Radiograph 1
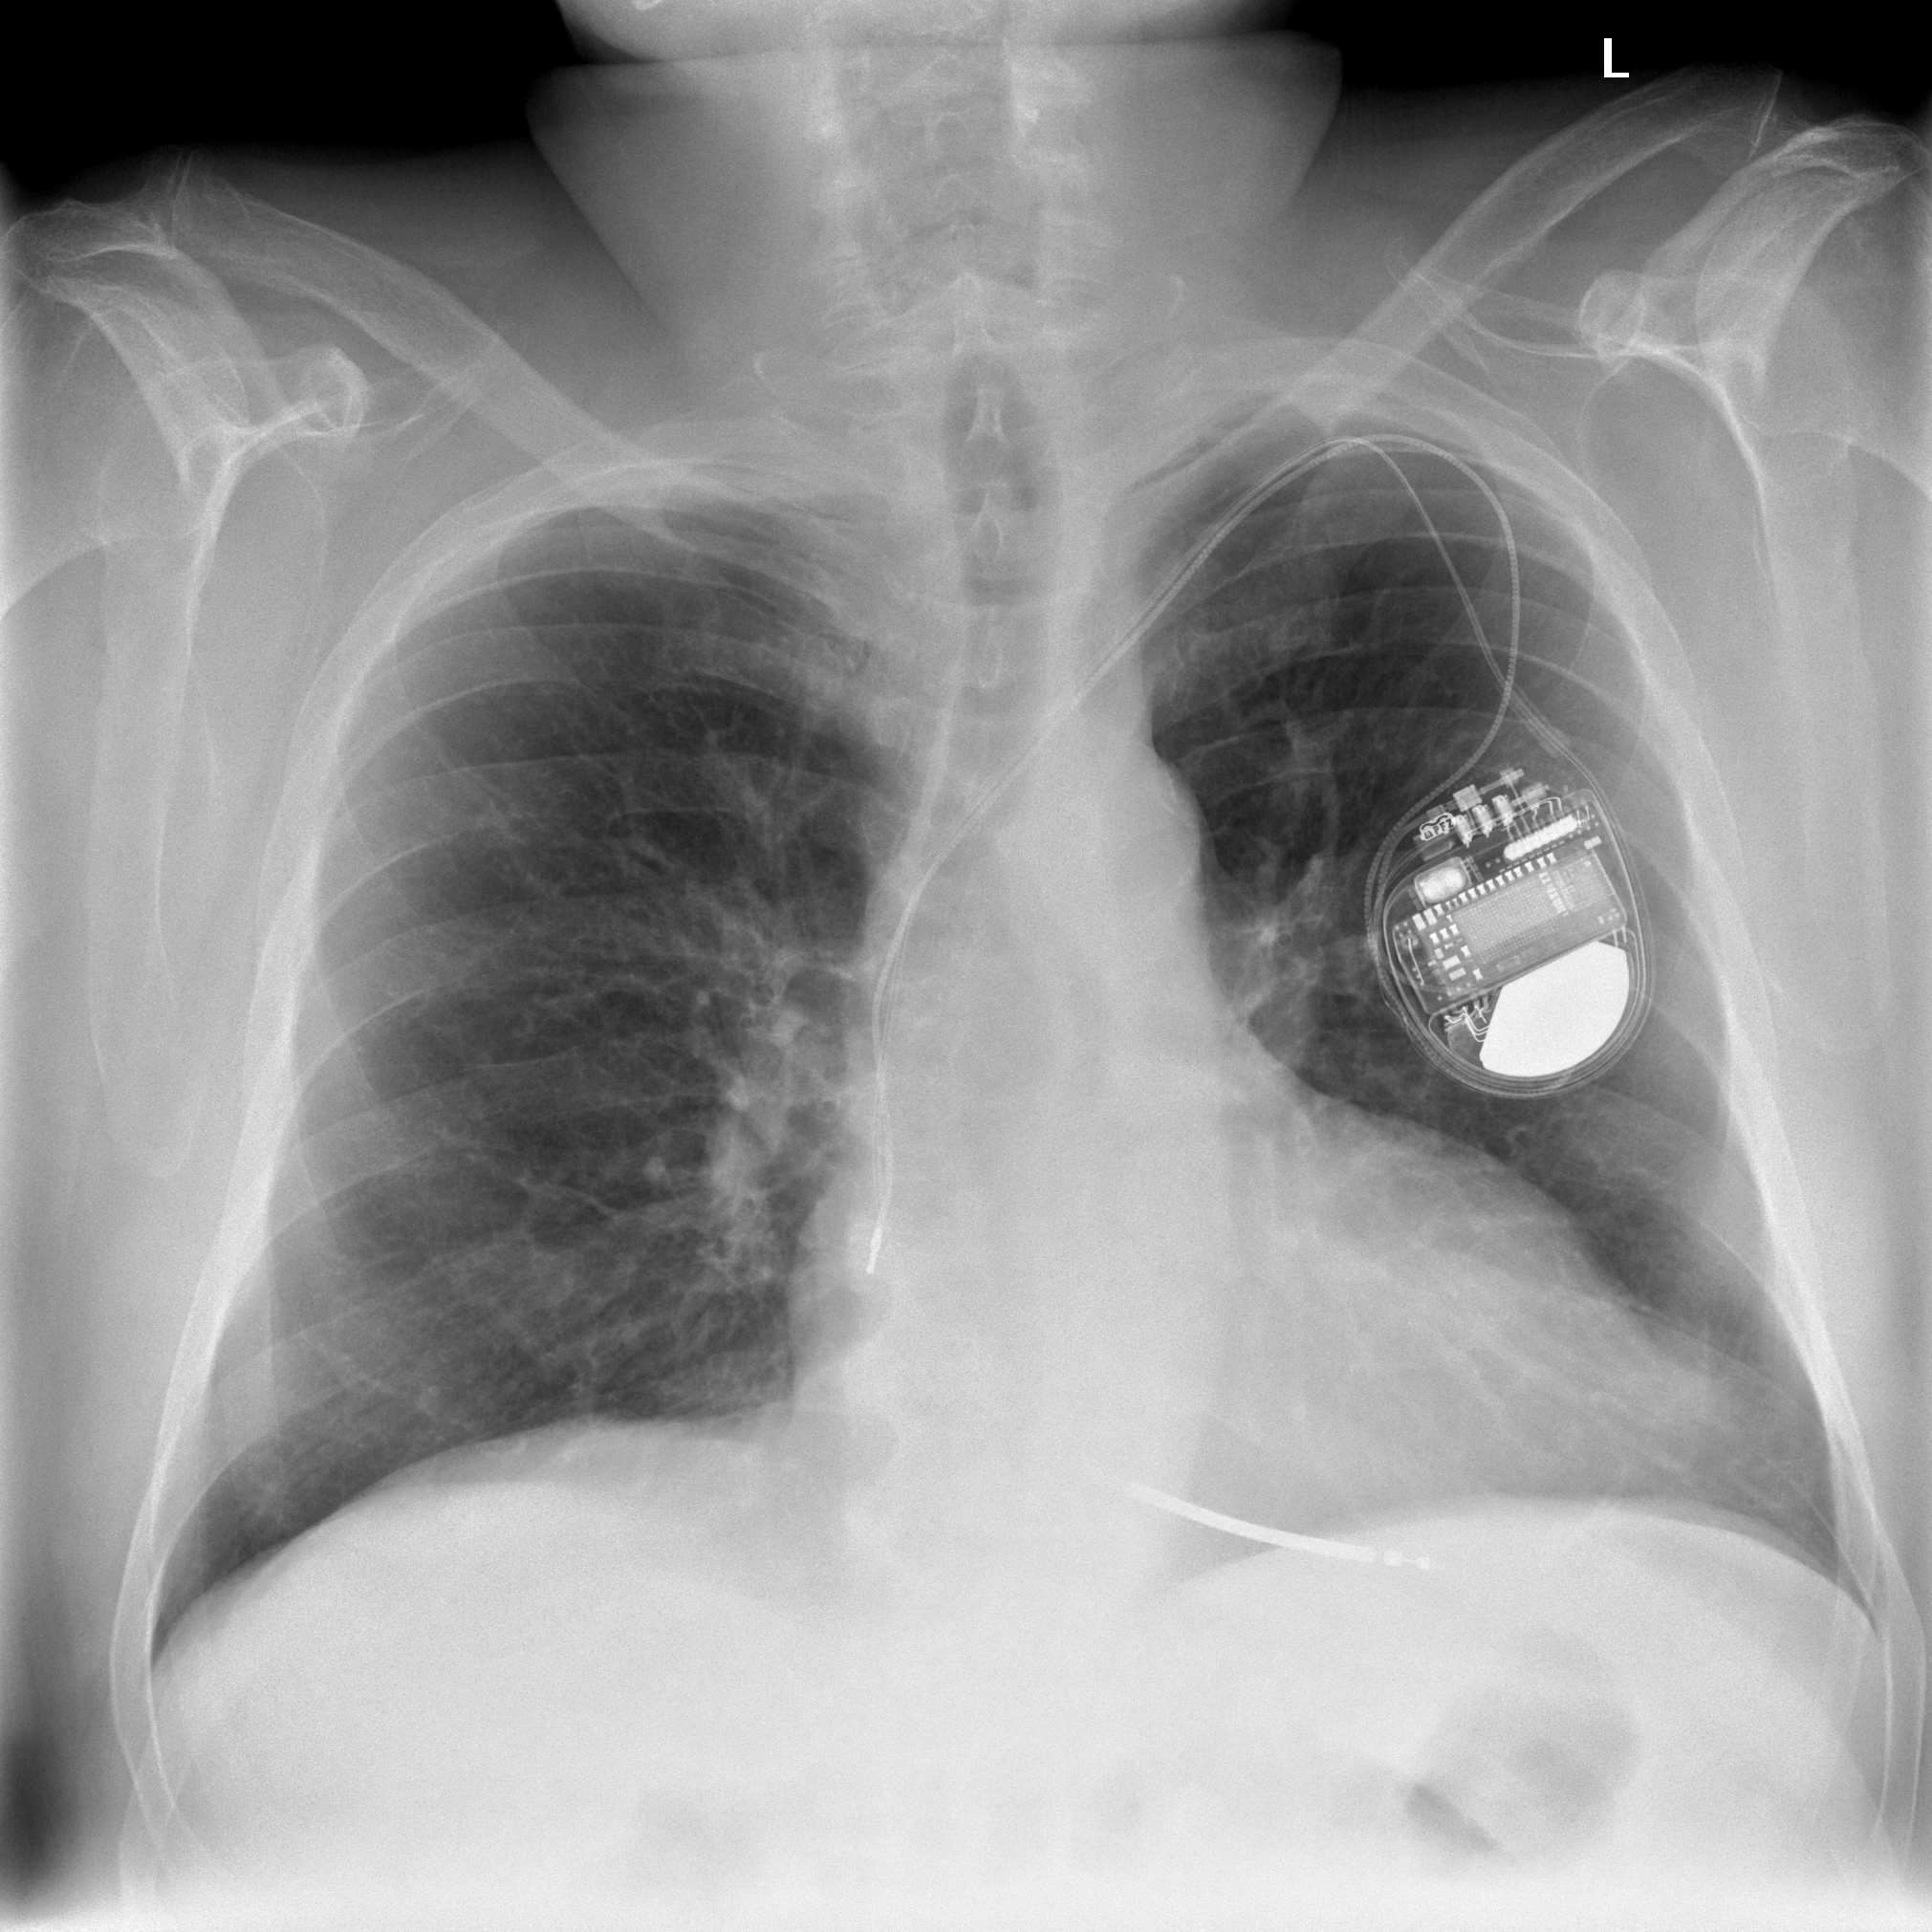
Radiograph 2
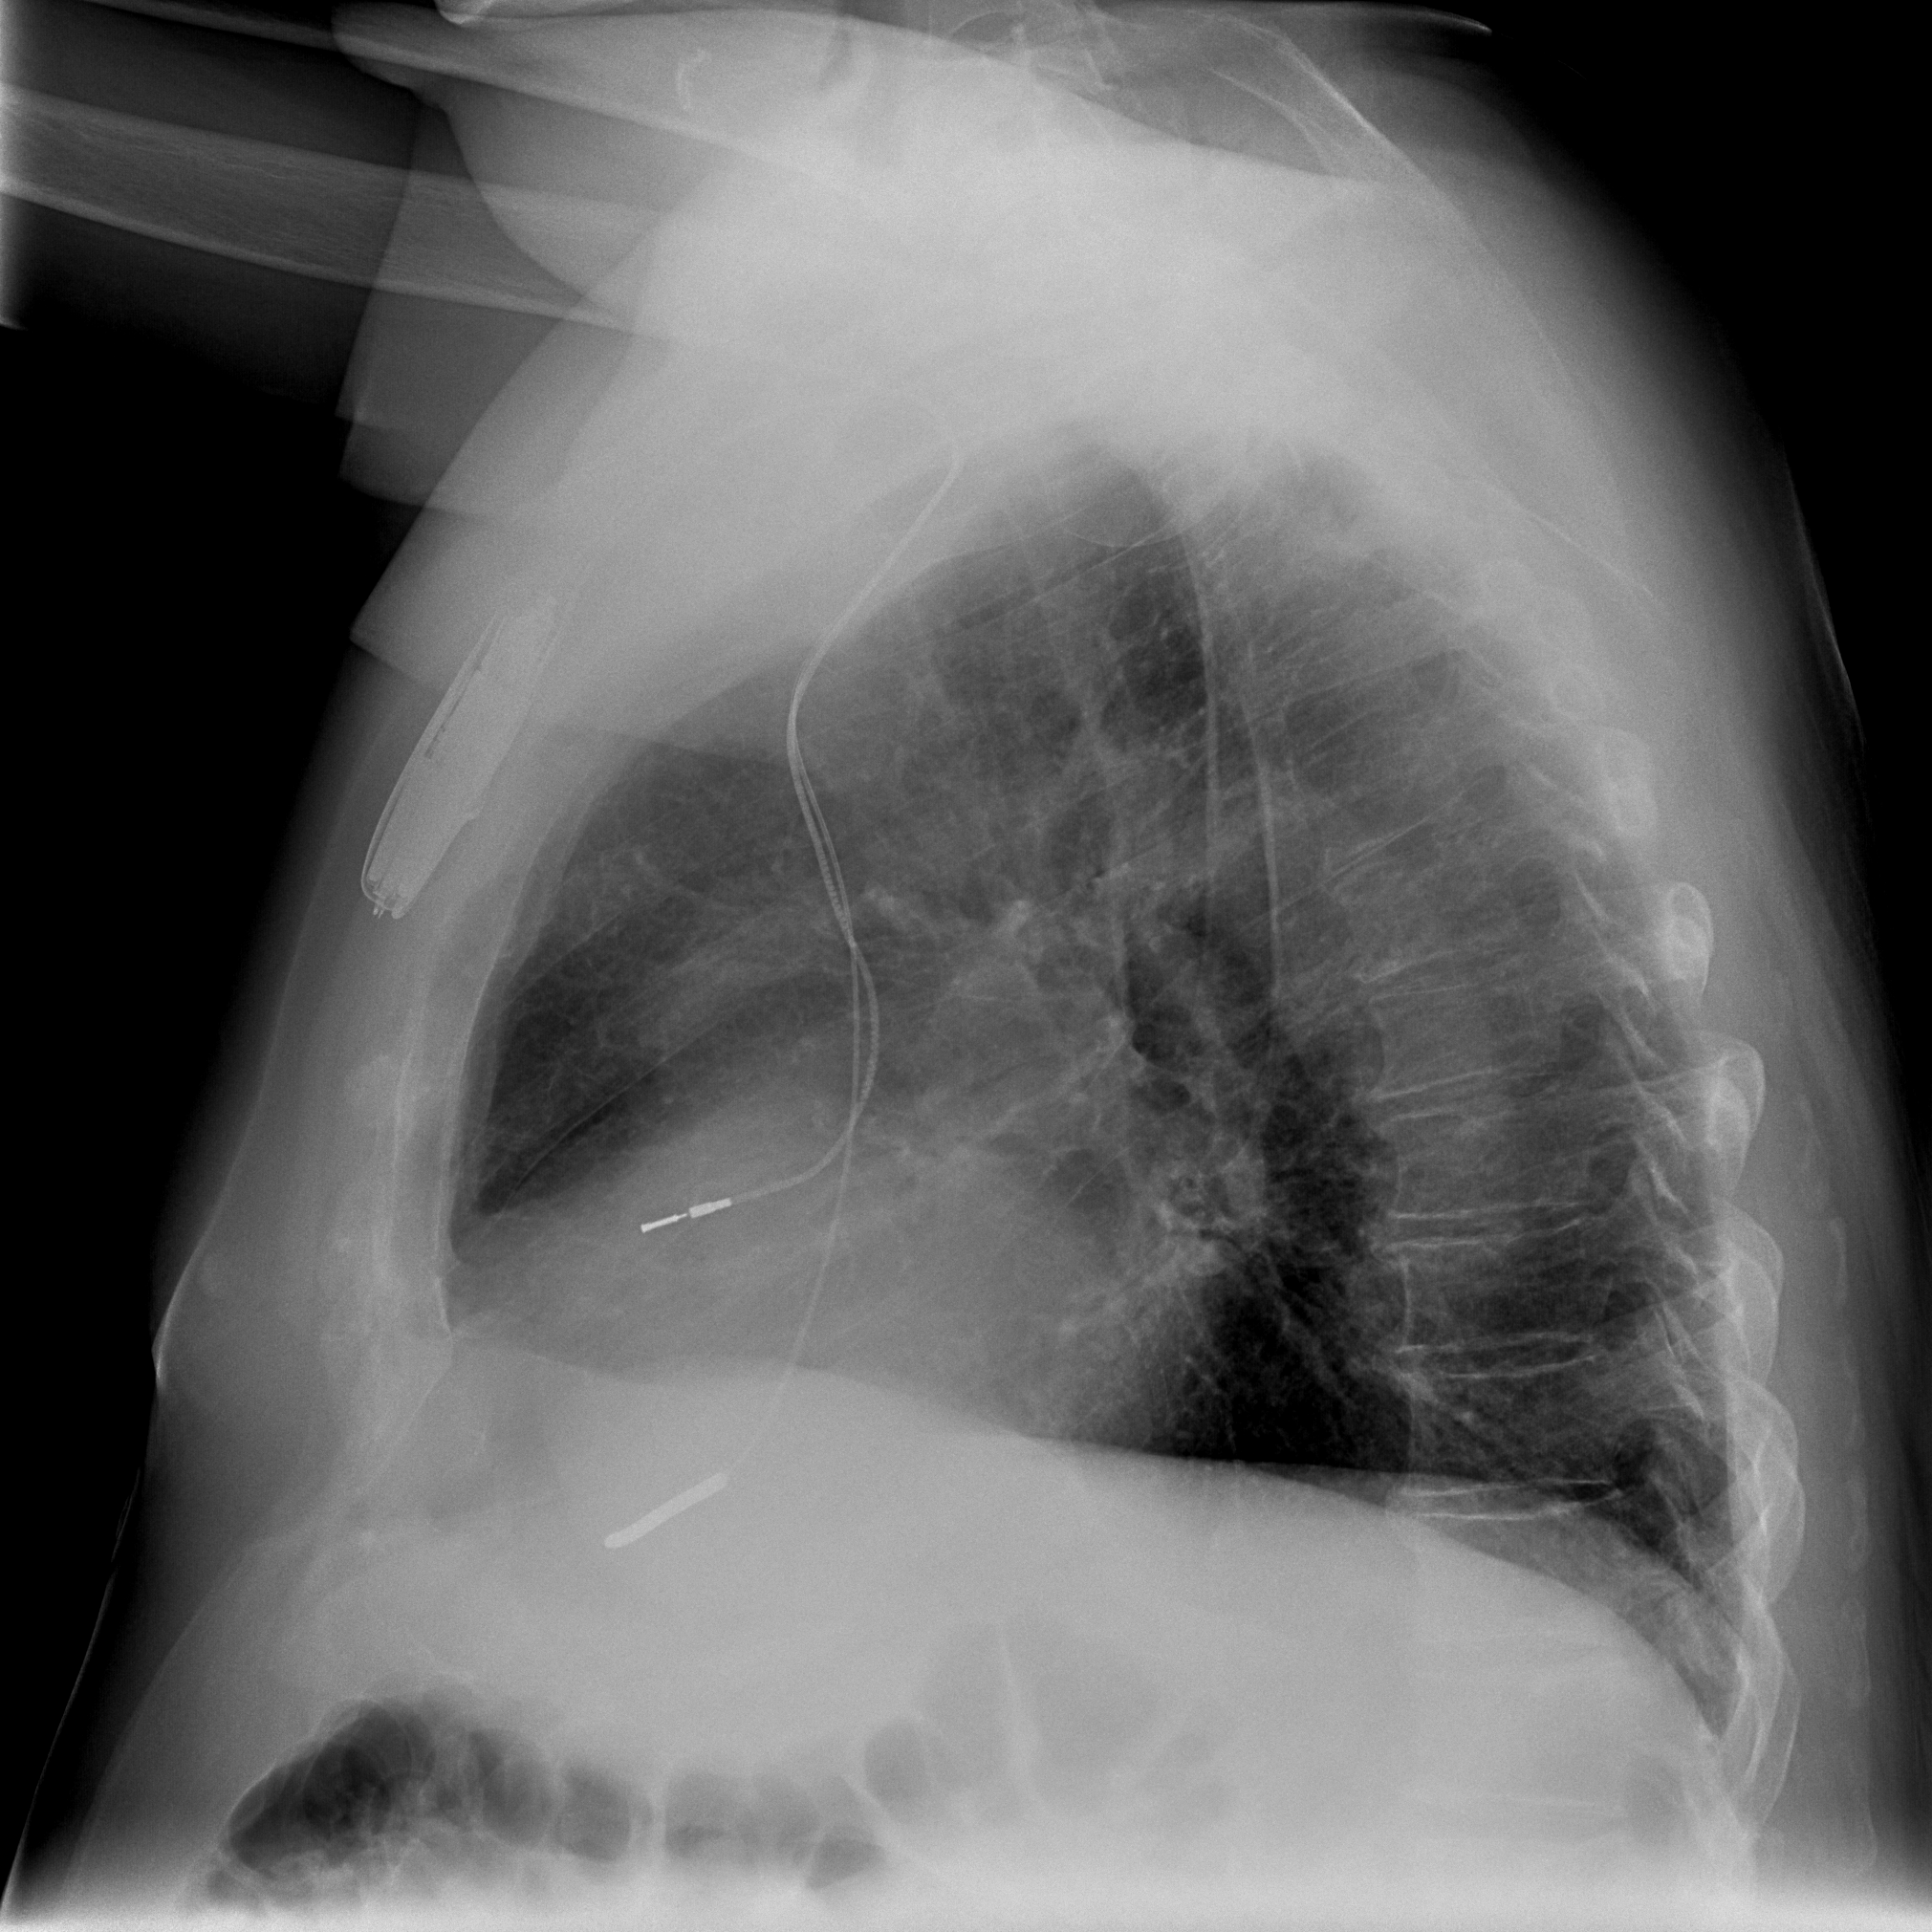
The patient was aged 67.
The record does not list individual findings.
Study: chest radiograph
View: PA (Radiograph 1), lateral (Radiograph 2)
Patient sex: male
SARS-CoV-2 swab result: positive (virus detected)
Finding label: no apparent lung abnormality